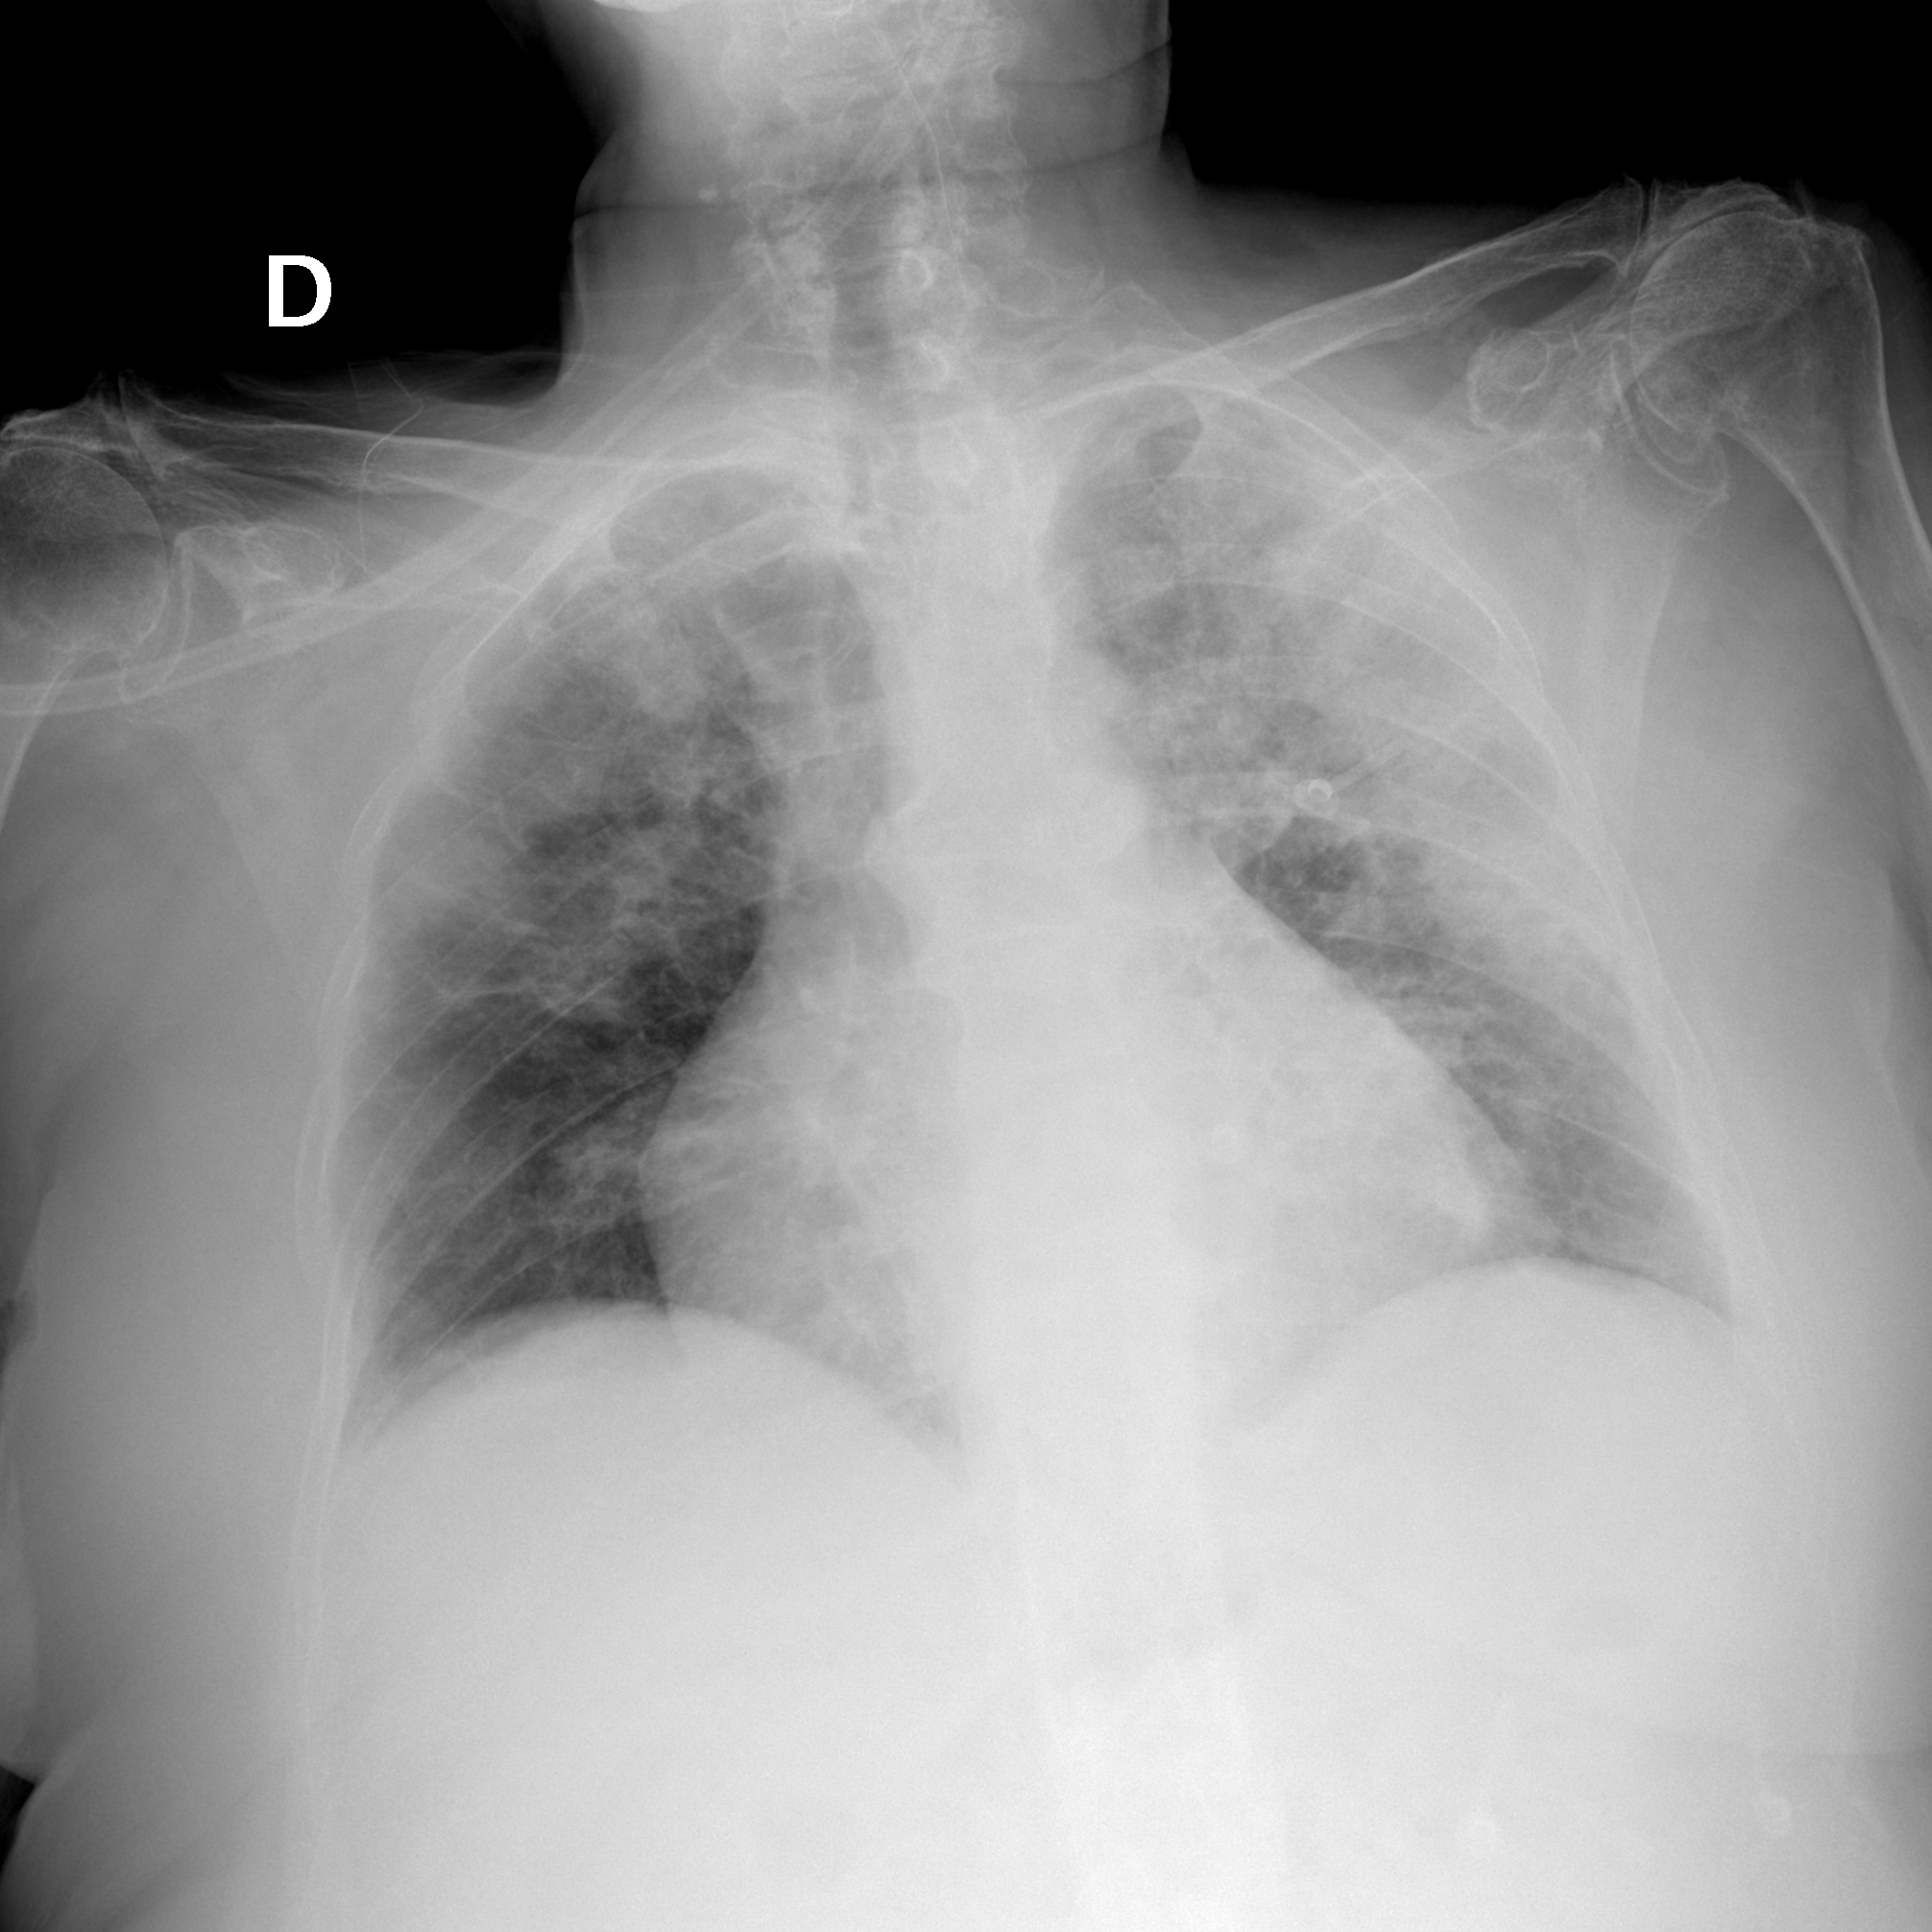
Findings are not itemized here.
Chest X-ray, anteroposterior (AP) projection.
The patient tested positive for COVID-19 on a nasopharyngeal swab.